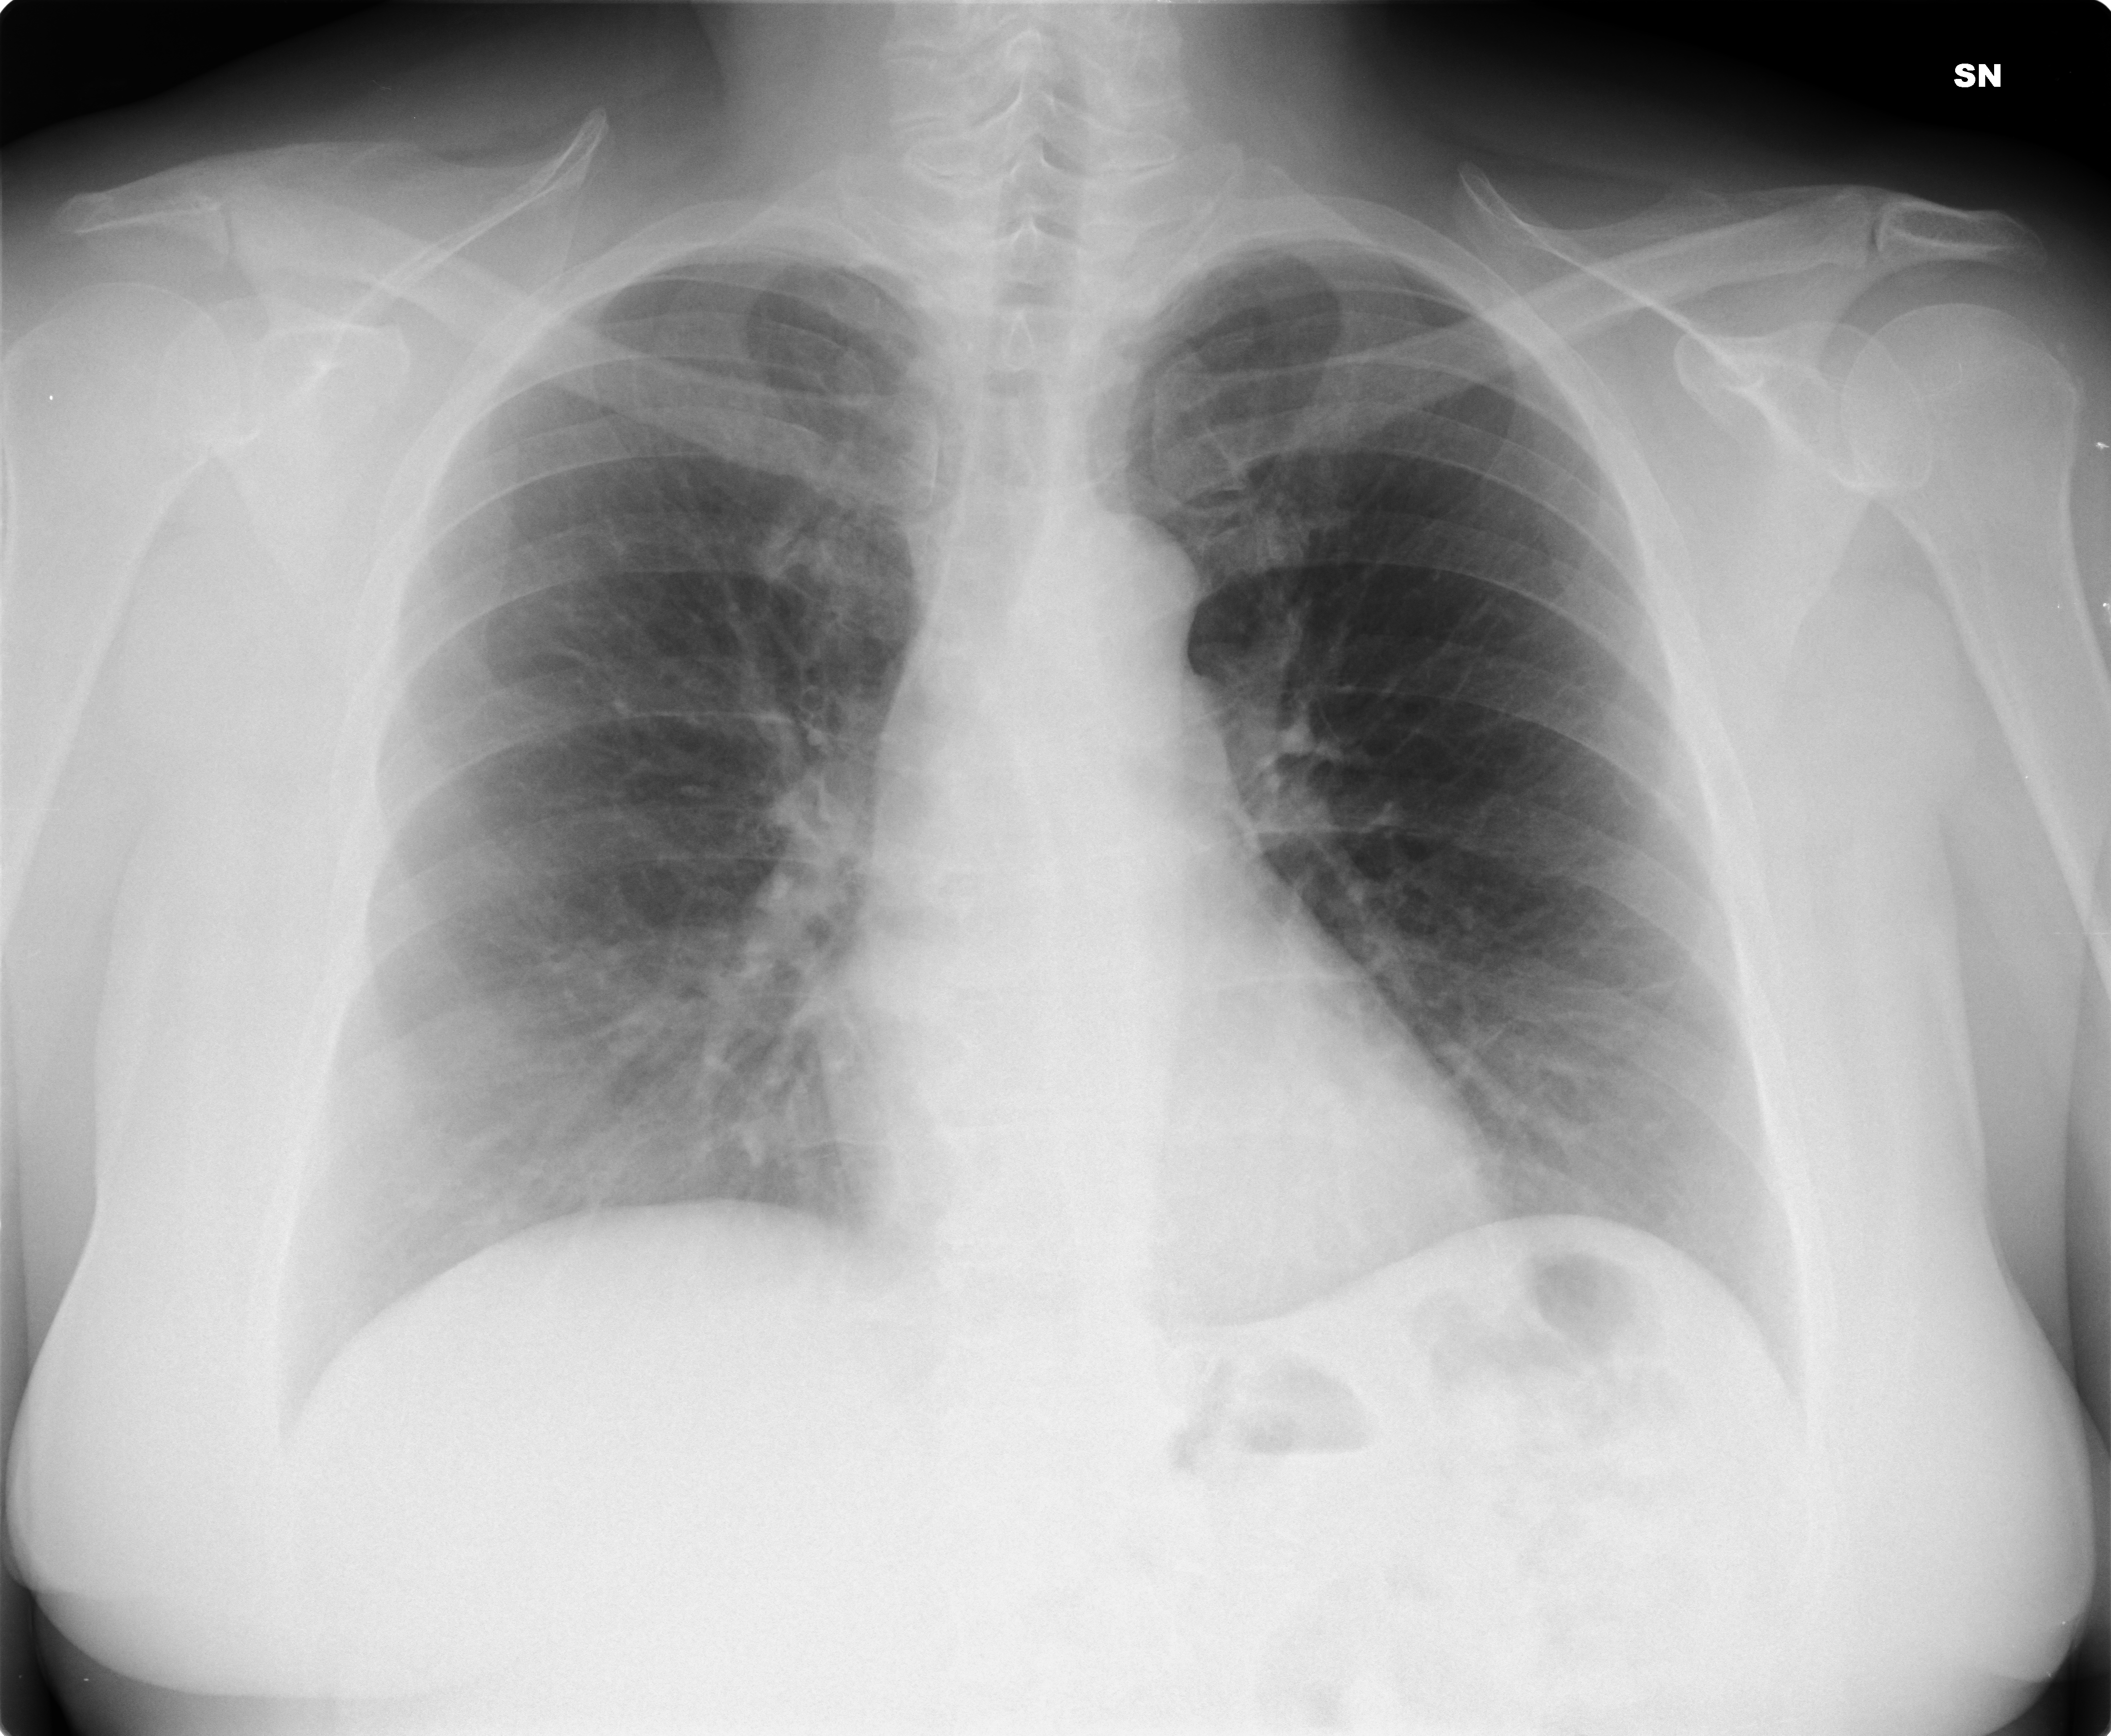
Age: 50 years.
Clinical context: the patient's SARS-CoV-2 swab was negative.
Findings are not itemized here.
{"exam": "chest X-ray", "sex": "female", "radiologist_review": "no apparent lung finding recorded"}